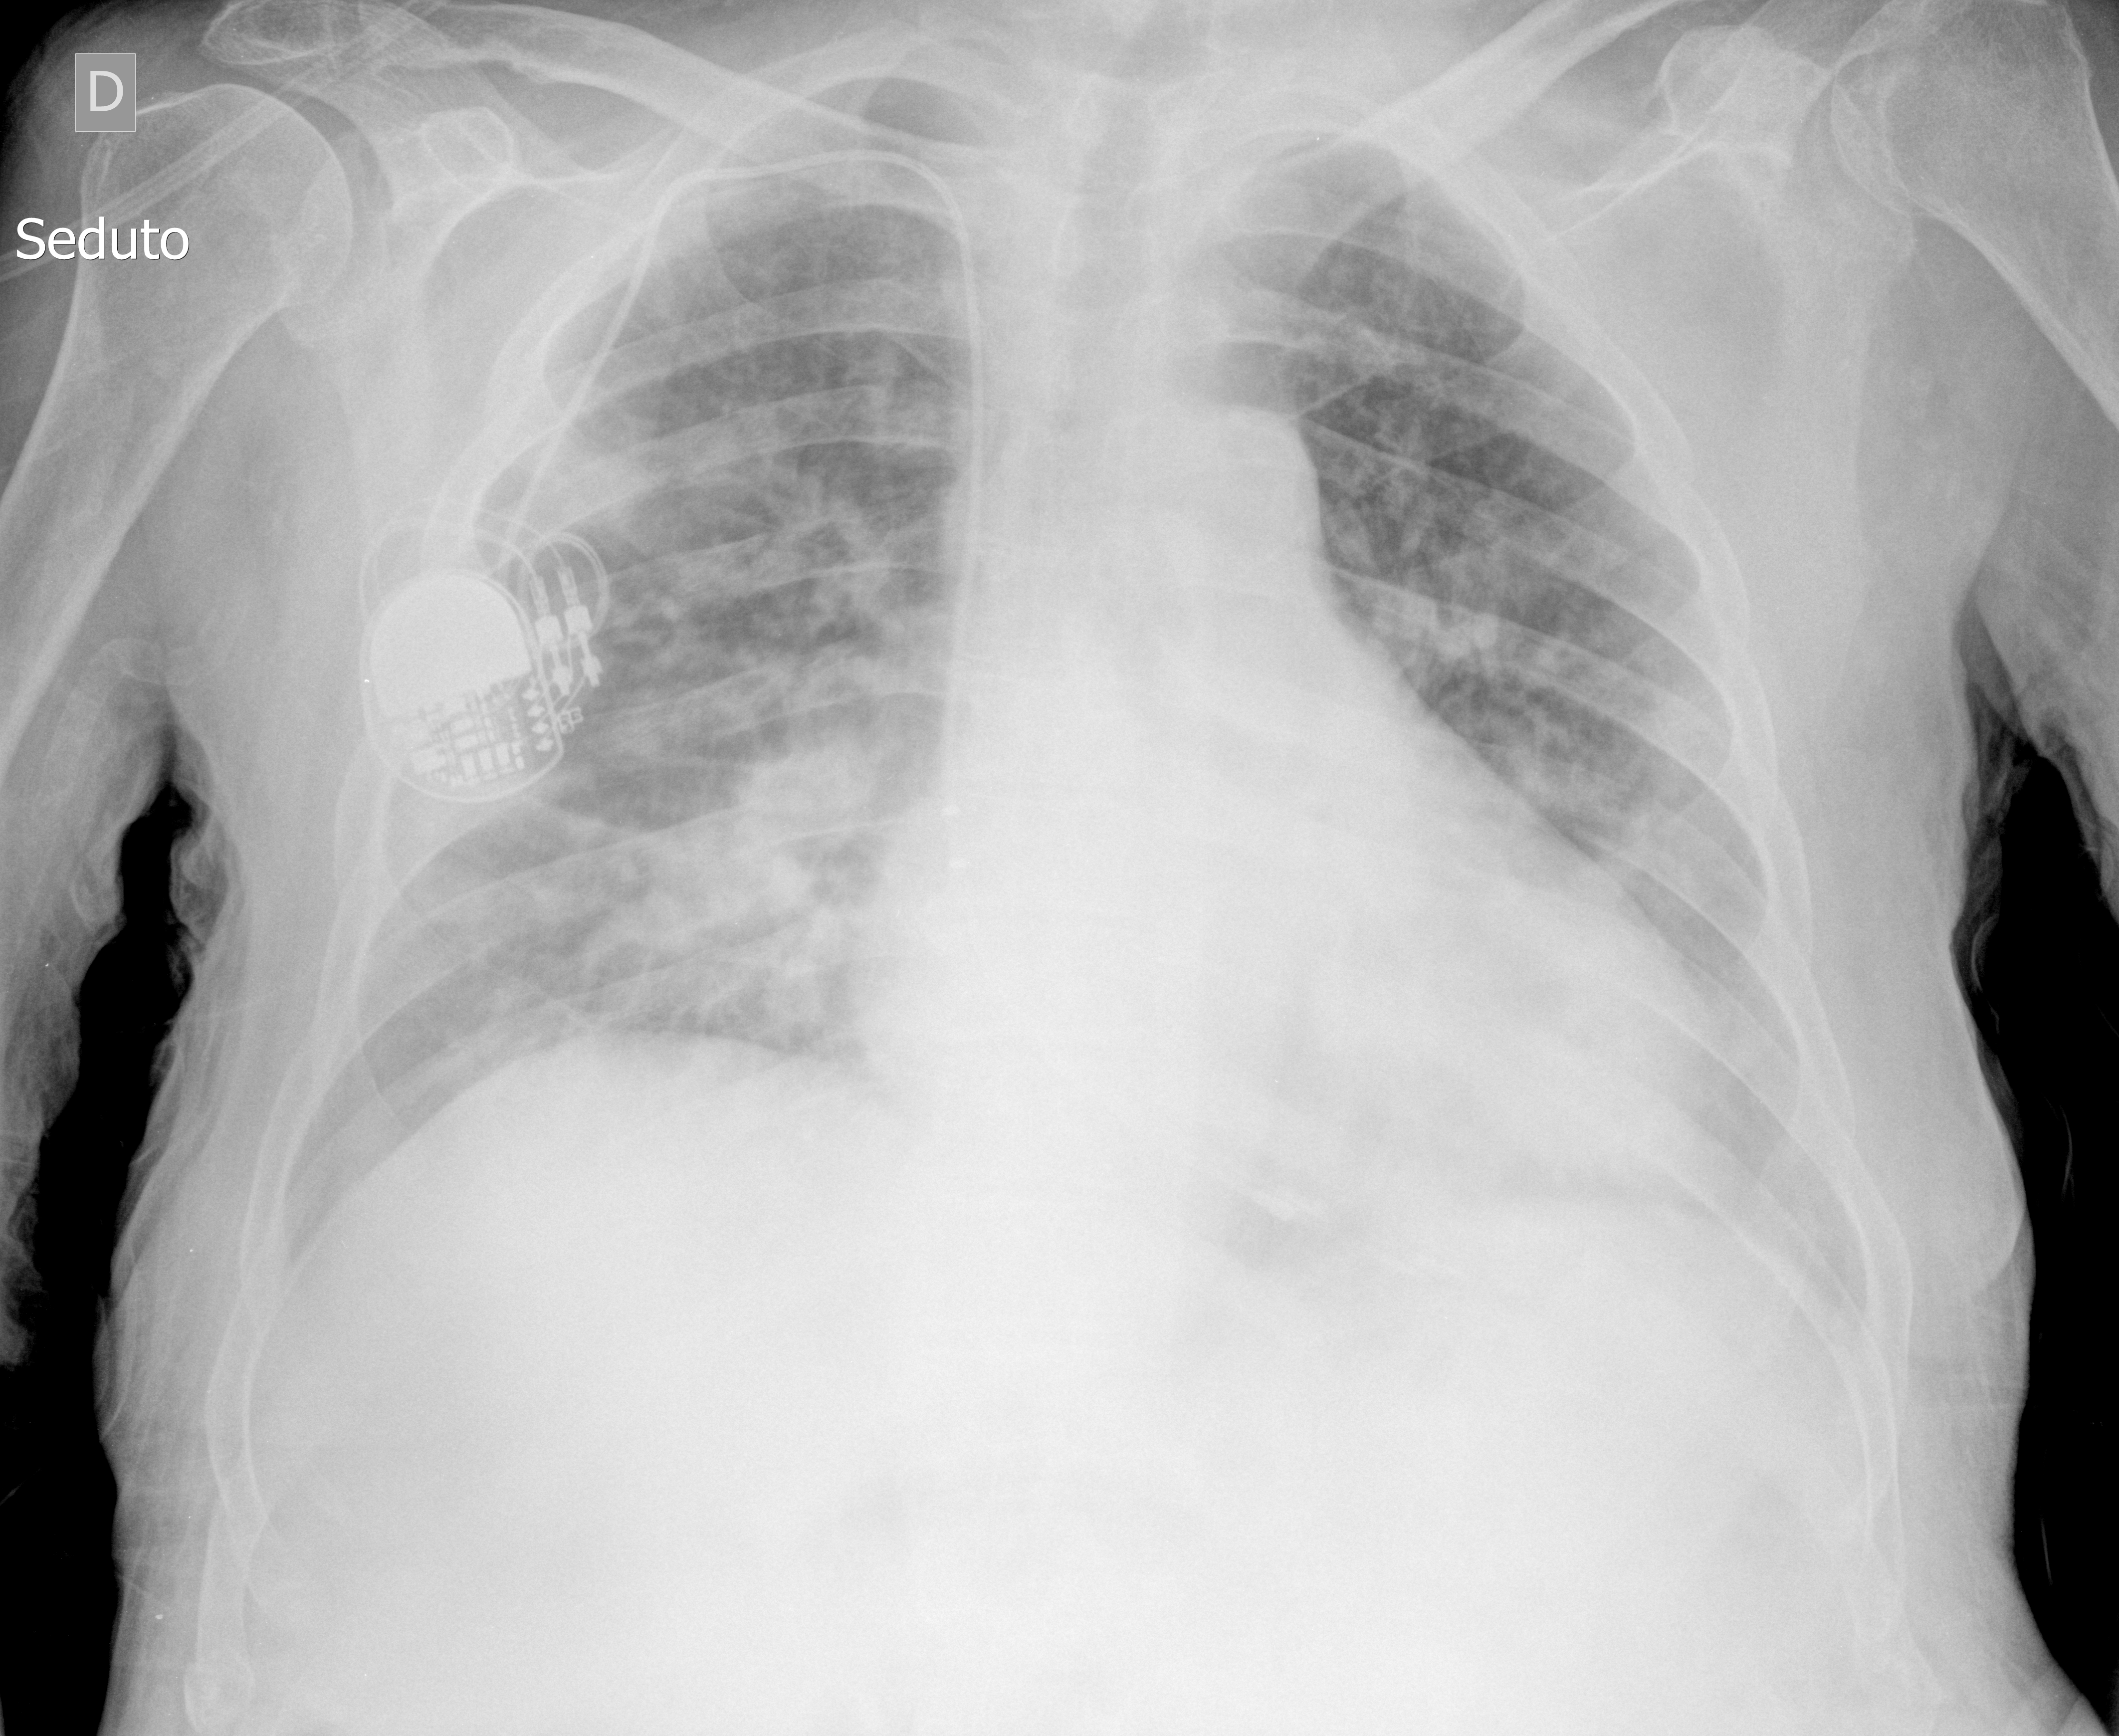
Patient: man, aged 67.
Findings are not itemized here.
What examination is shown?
Examination: chest radiograph, single AP view.
A nasopharyngeal swab confirmed SARS-CoV-2 infection in this patient.